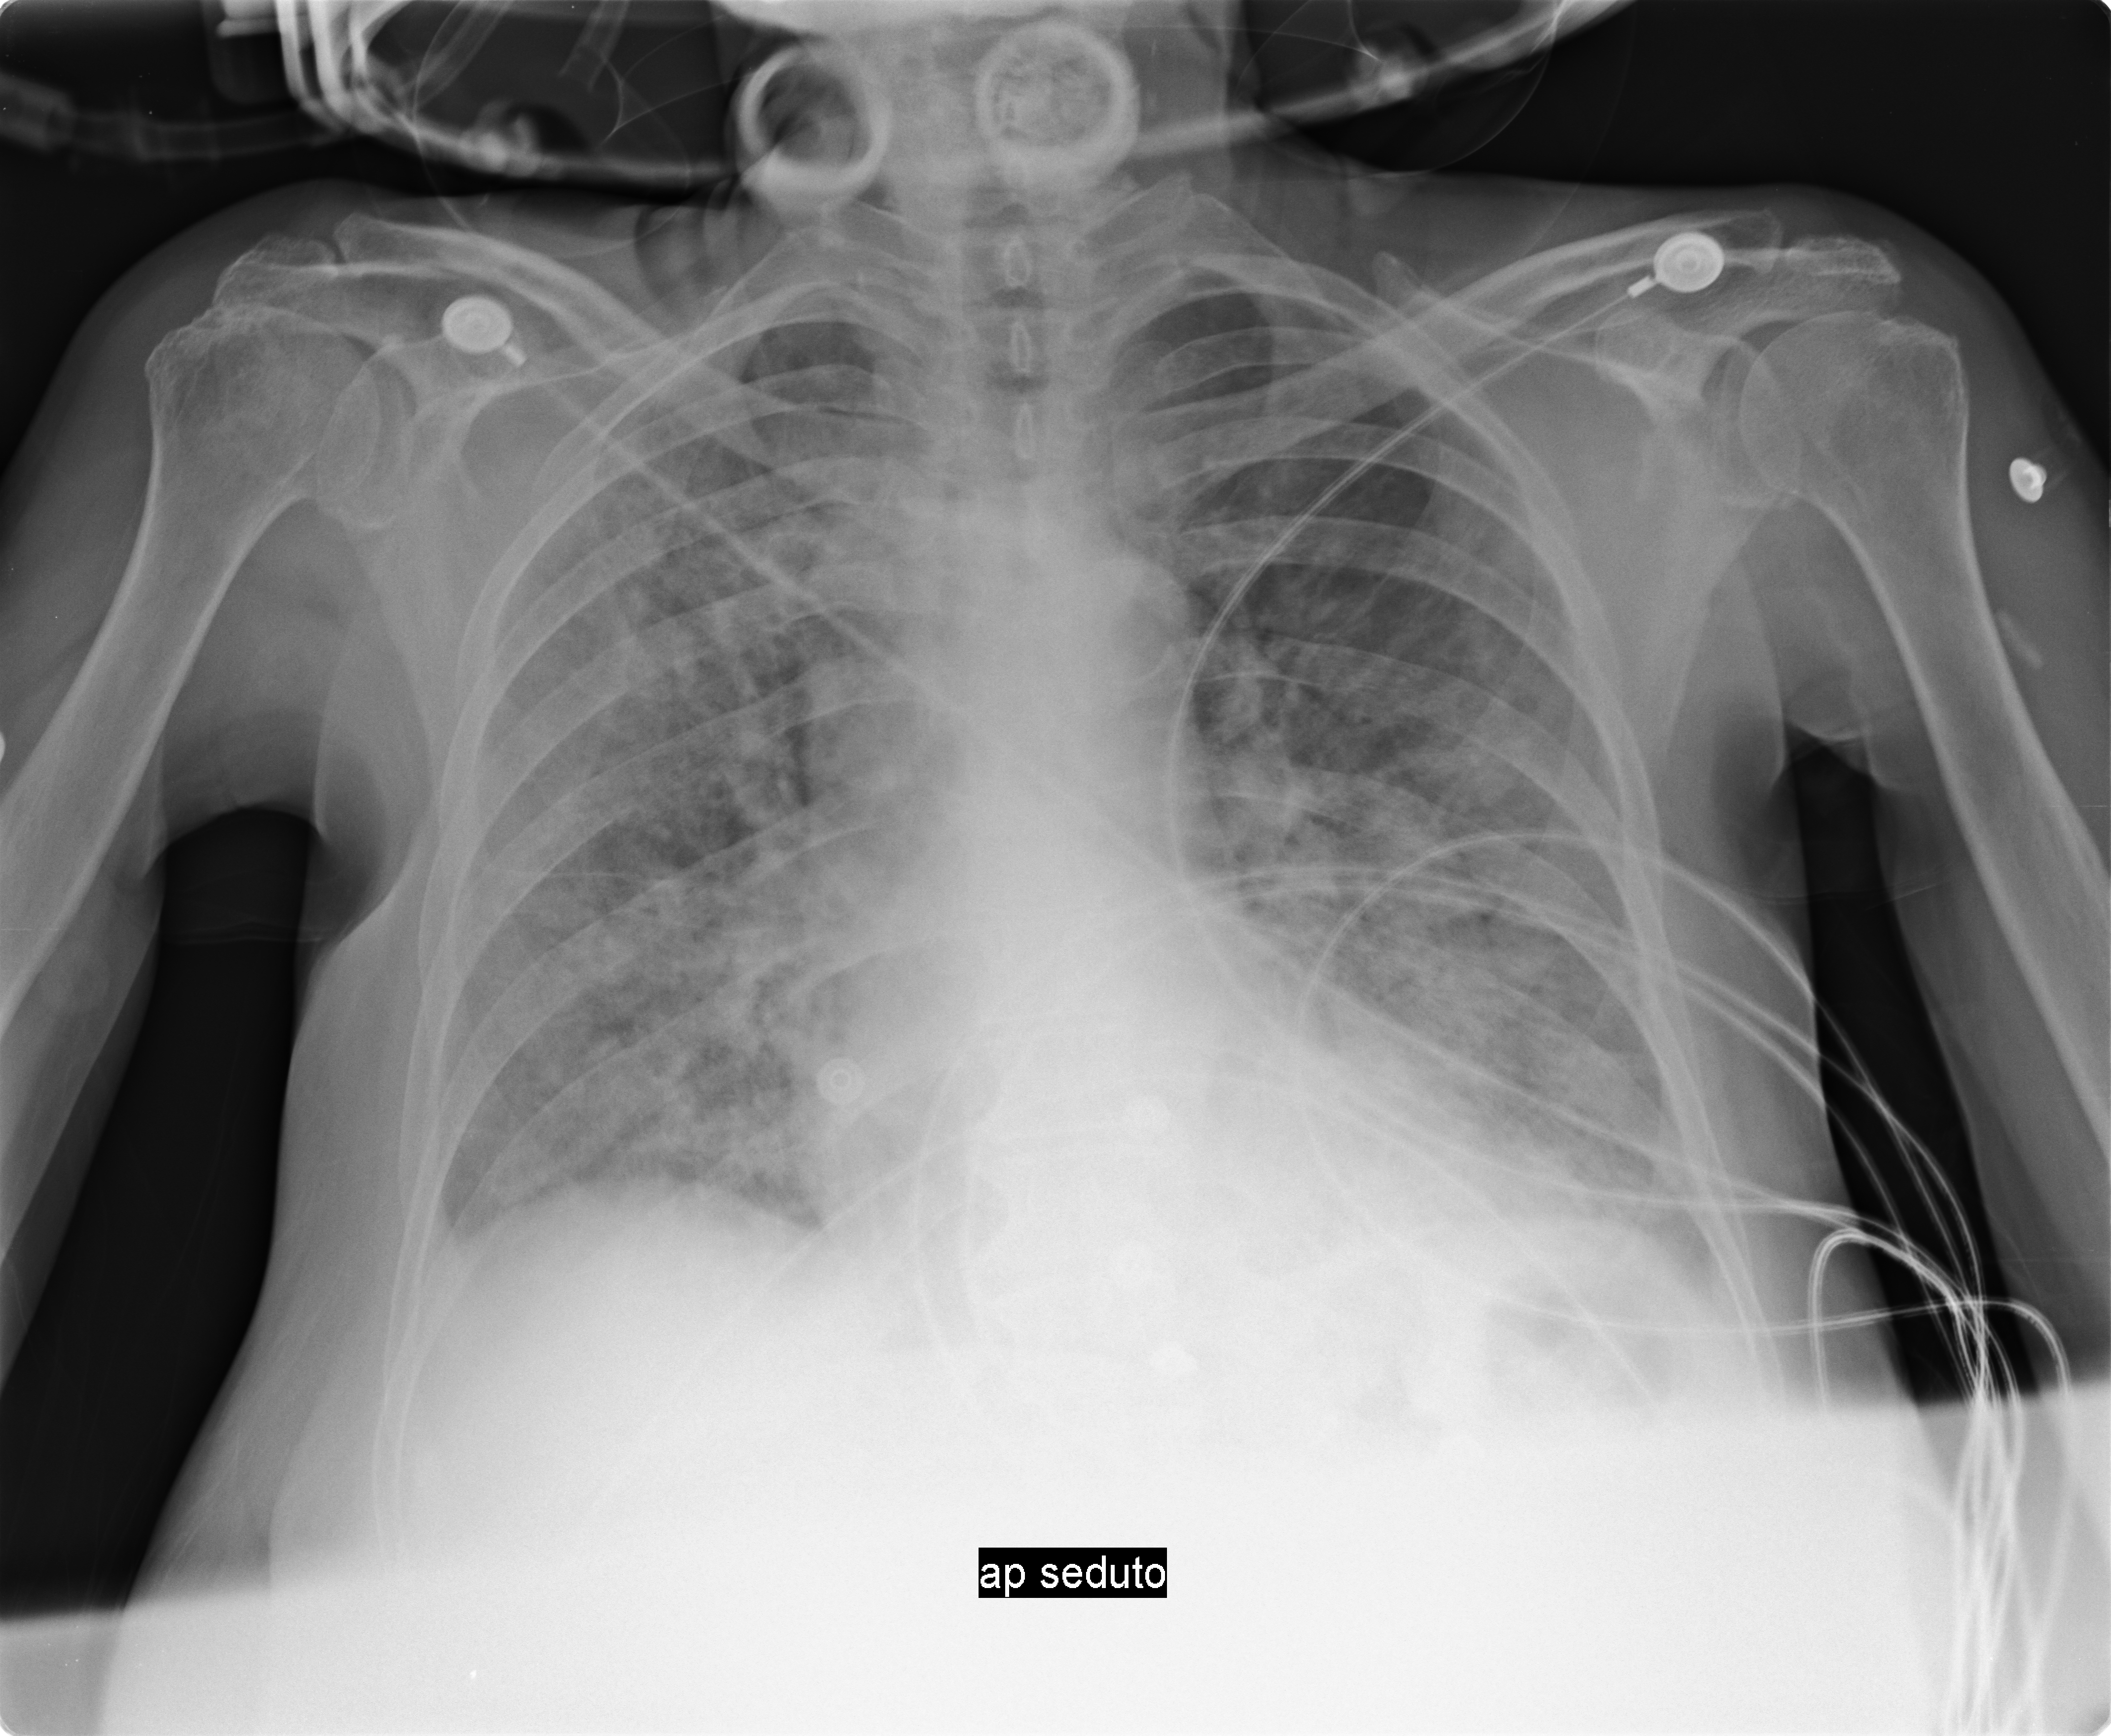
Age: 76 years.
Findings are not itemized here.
Examination: chest X-ray
Sex: female
COVID-19 swab: positive (virus detected)
Radiologist review: abnormal (finding recorded)